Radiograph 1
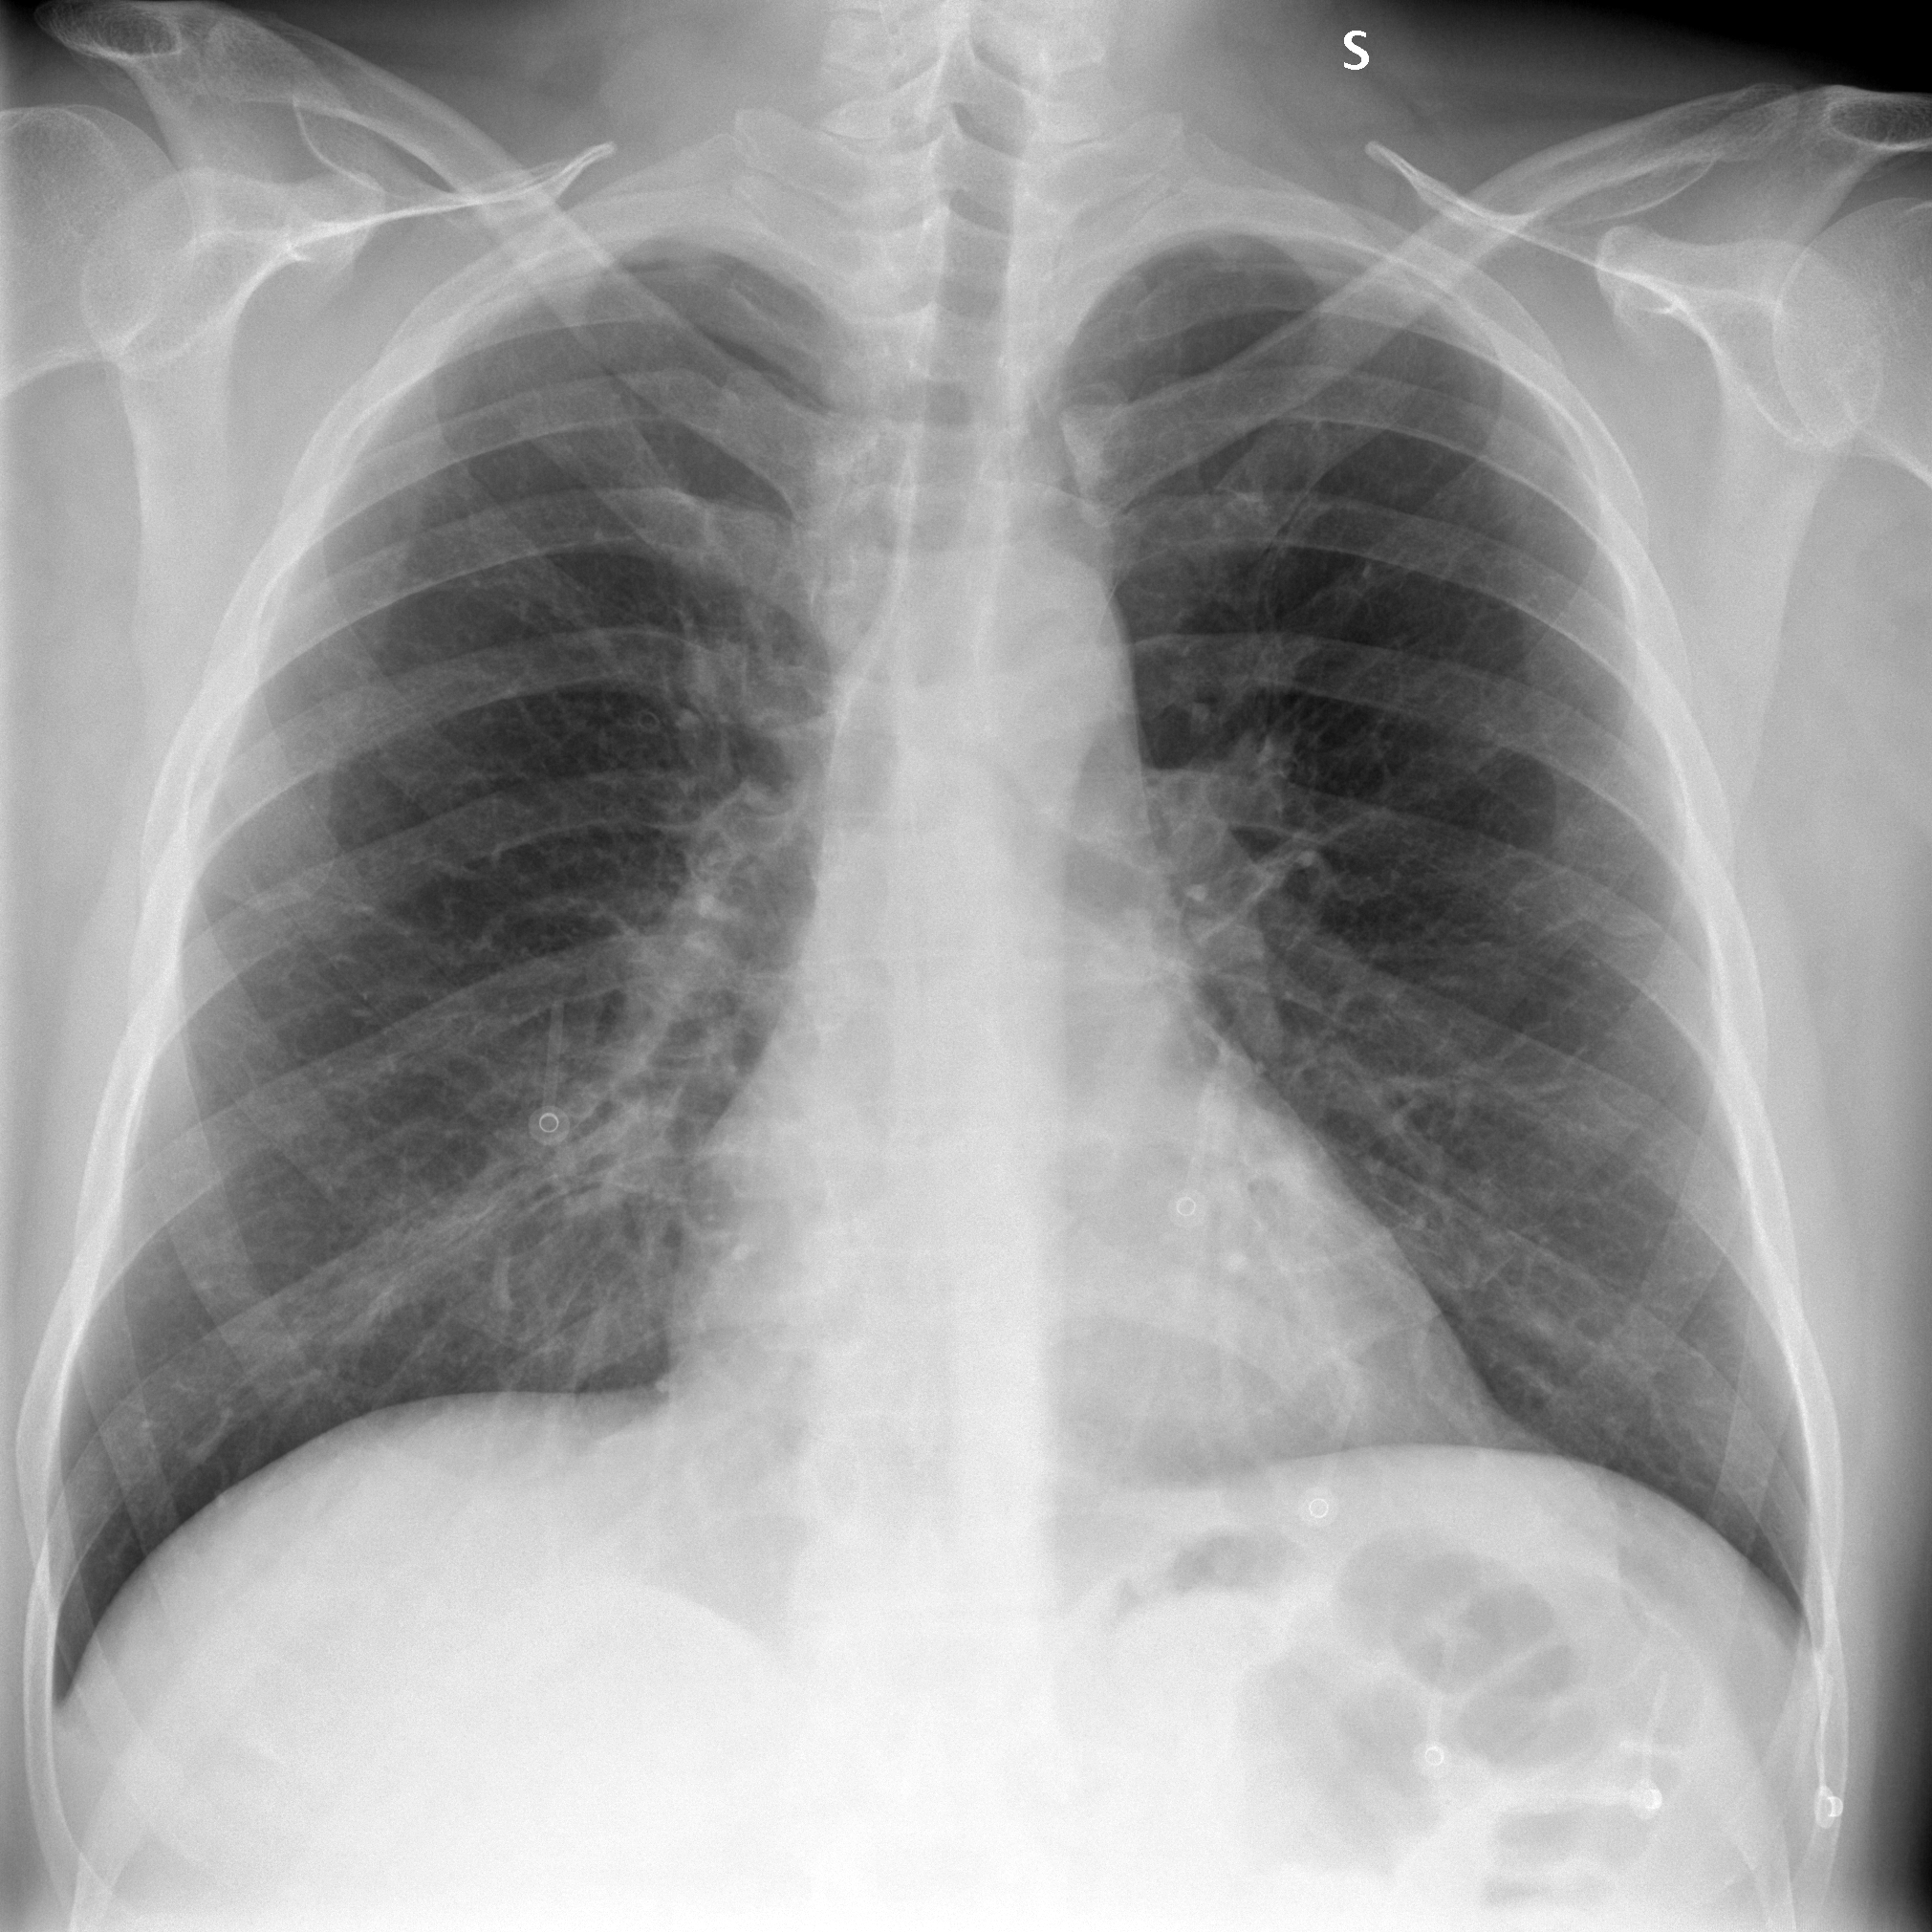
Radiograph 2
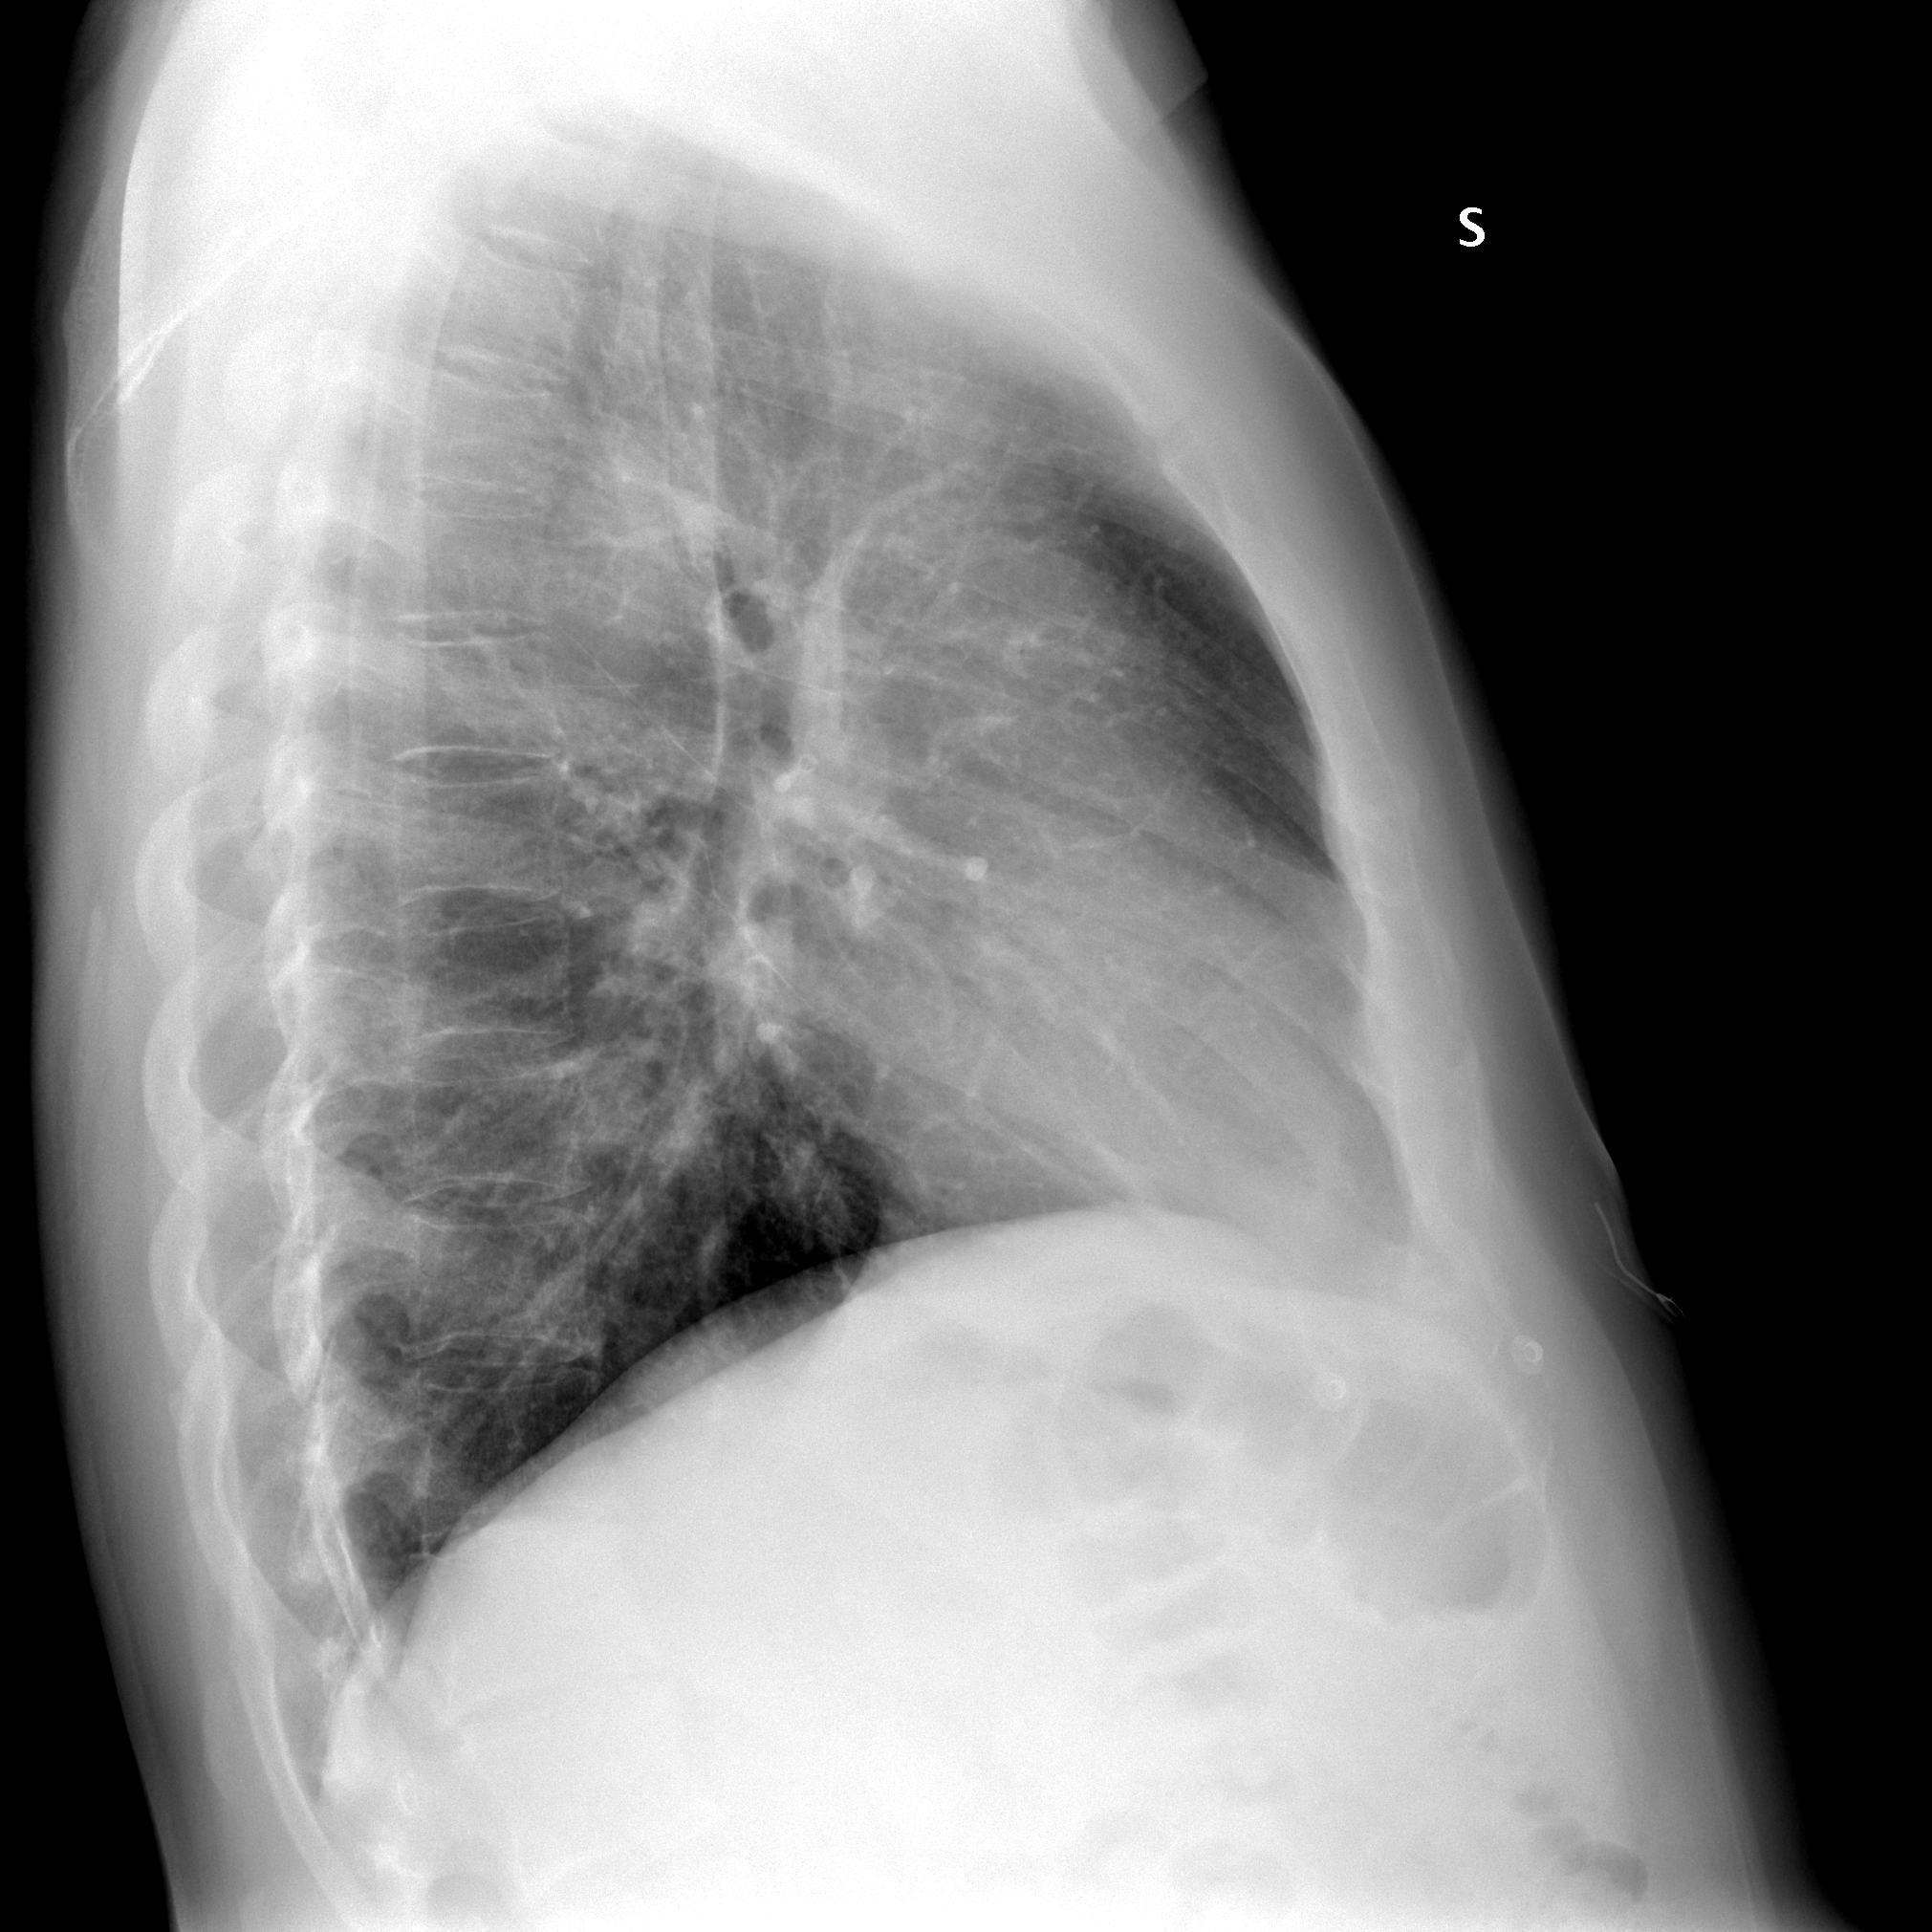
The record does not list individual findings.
Chest X-ray, two images: PA (Radiograph 1), lateral (Radiograph 2).
The nasopharyngeal swab was negative for SARS-CoV-2.
The examination was classed as showing no apparent lung pathology.